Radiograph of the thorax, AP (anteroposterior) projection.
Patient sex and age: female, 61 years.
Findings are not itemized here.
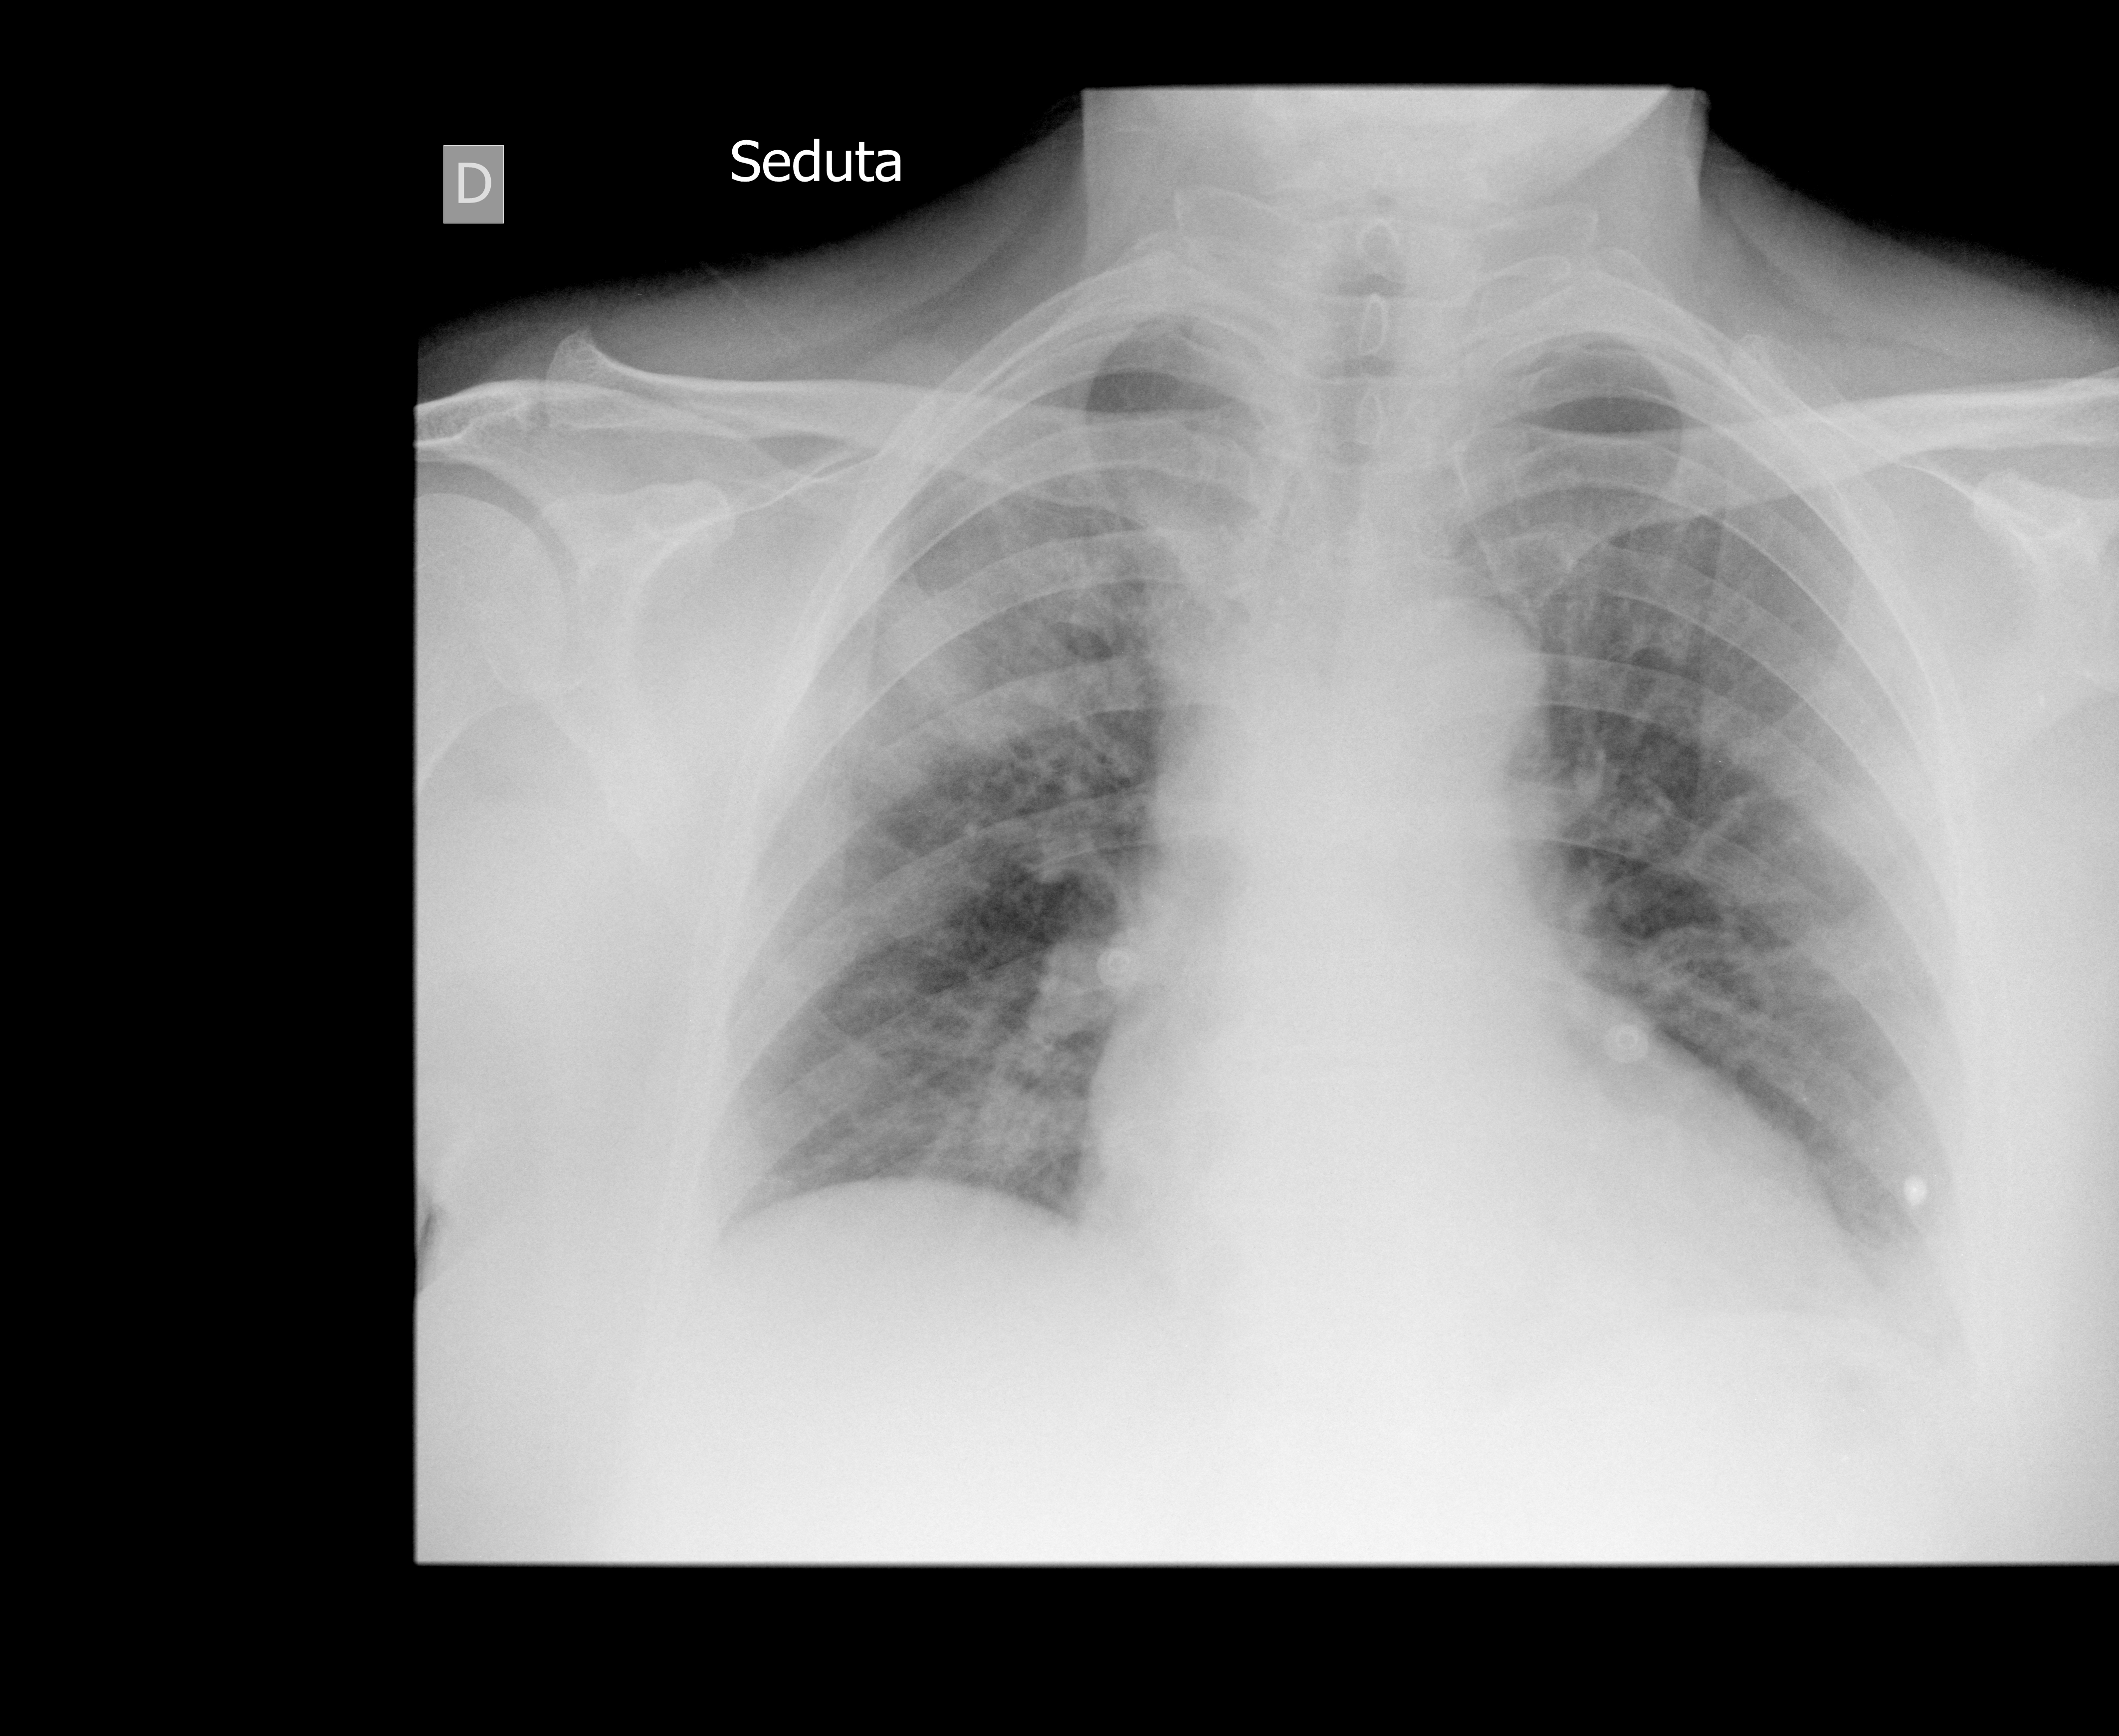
SARS-CoV-2 swab:
Positive.